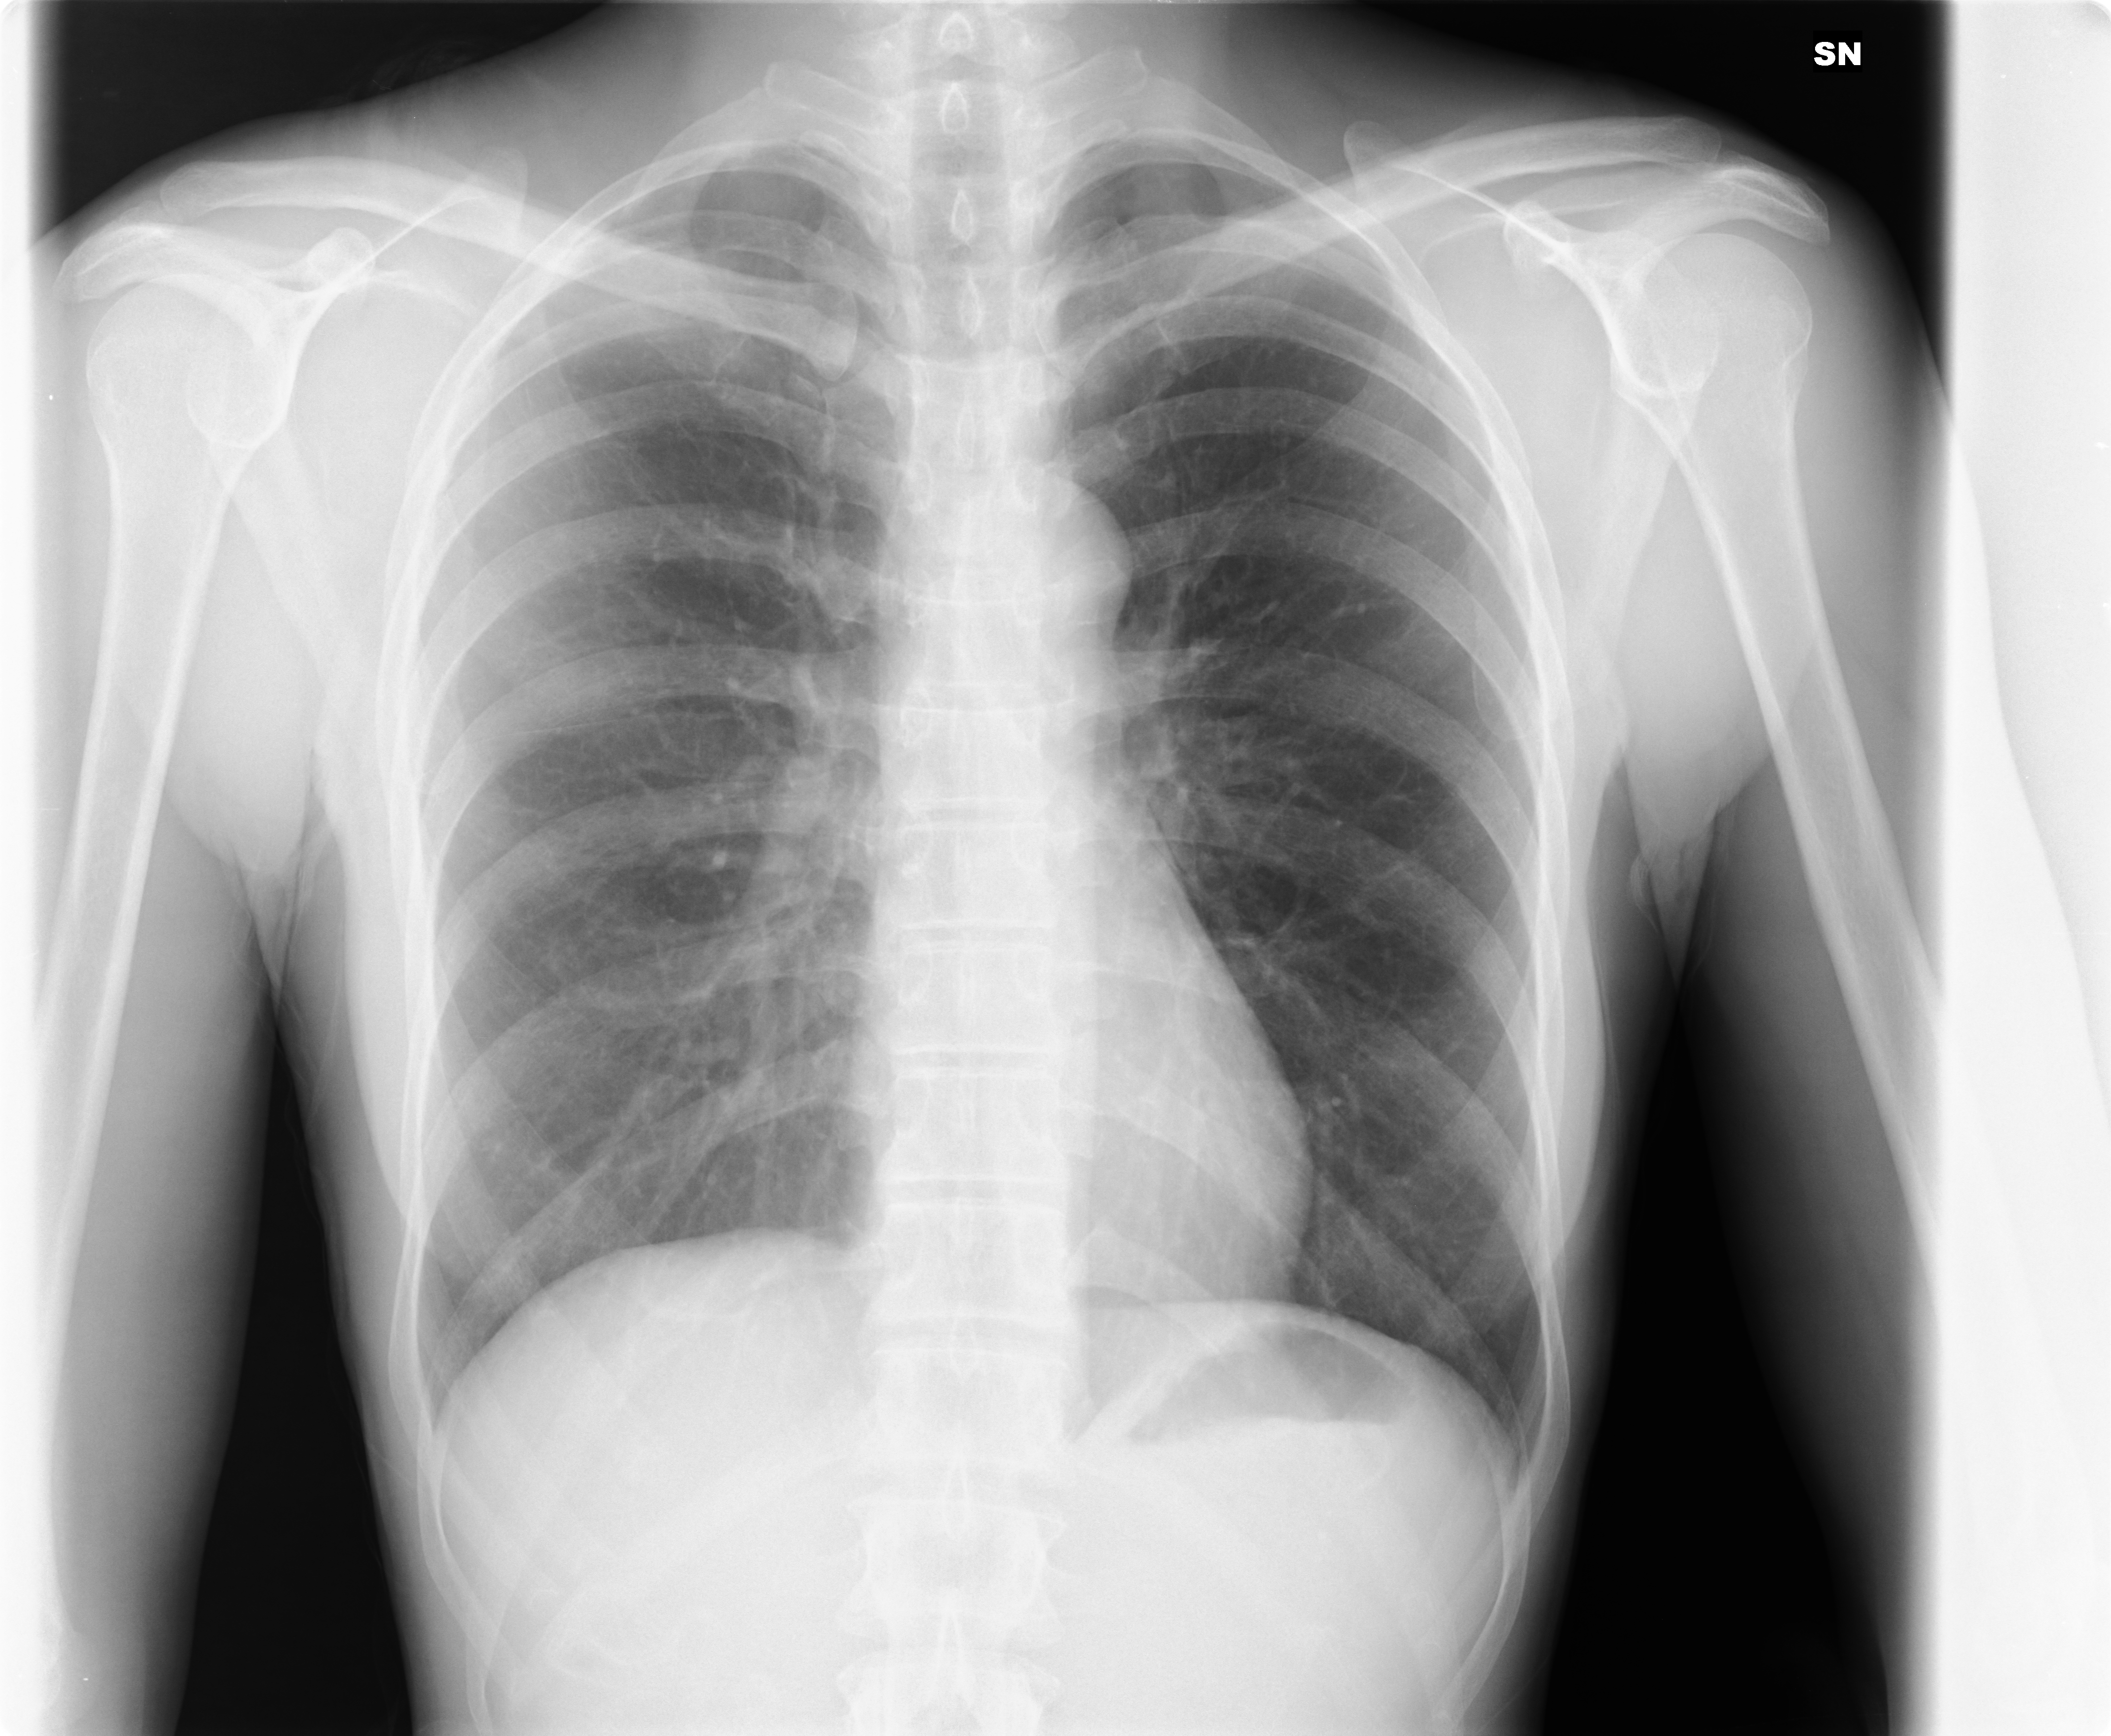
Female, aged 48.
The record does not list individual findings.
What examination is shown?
Chest radiograph.
Laboratory testing of a nasopharyngeal swab was negative for SARS-CoV-2.
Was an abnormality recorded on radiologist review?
Yes. Radiologists classed the examination as showing a radiological finding.